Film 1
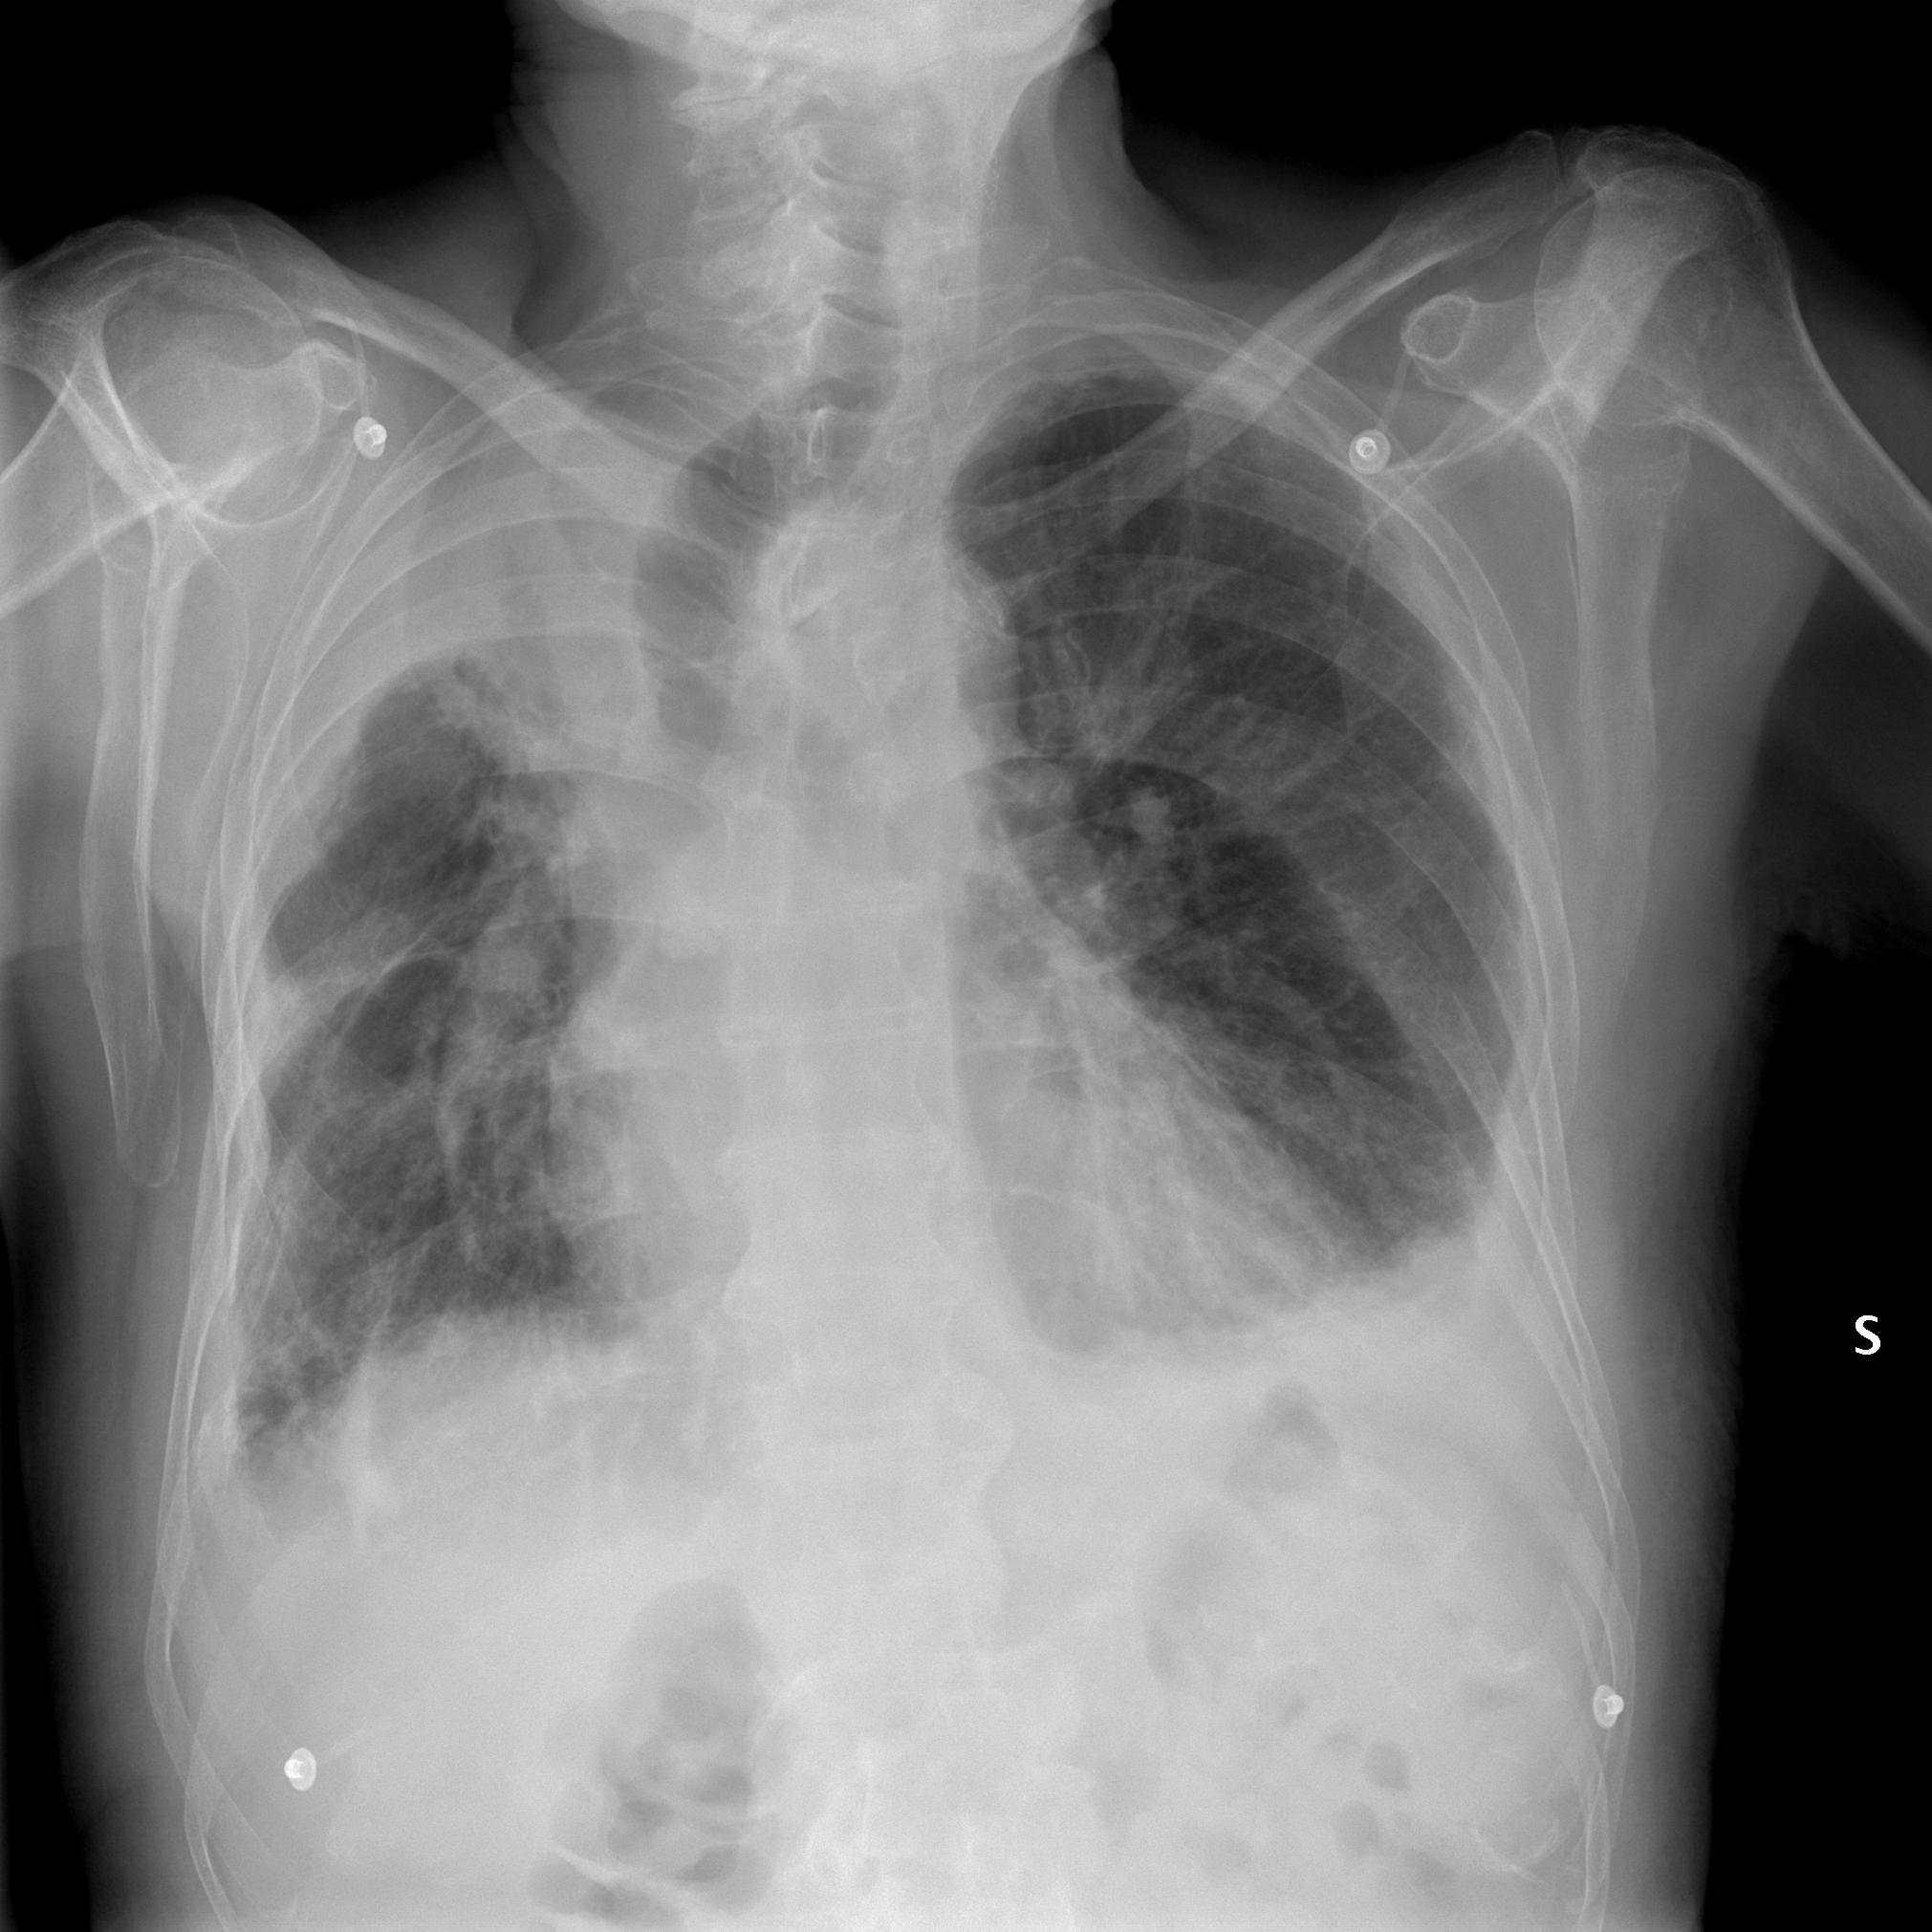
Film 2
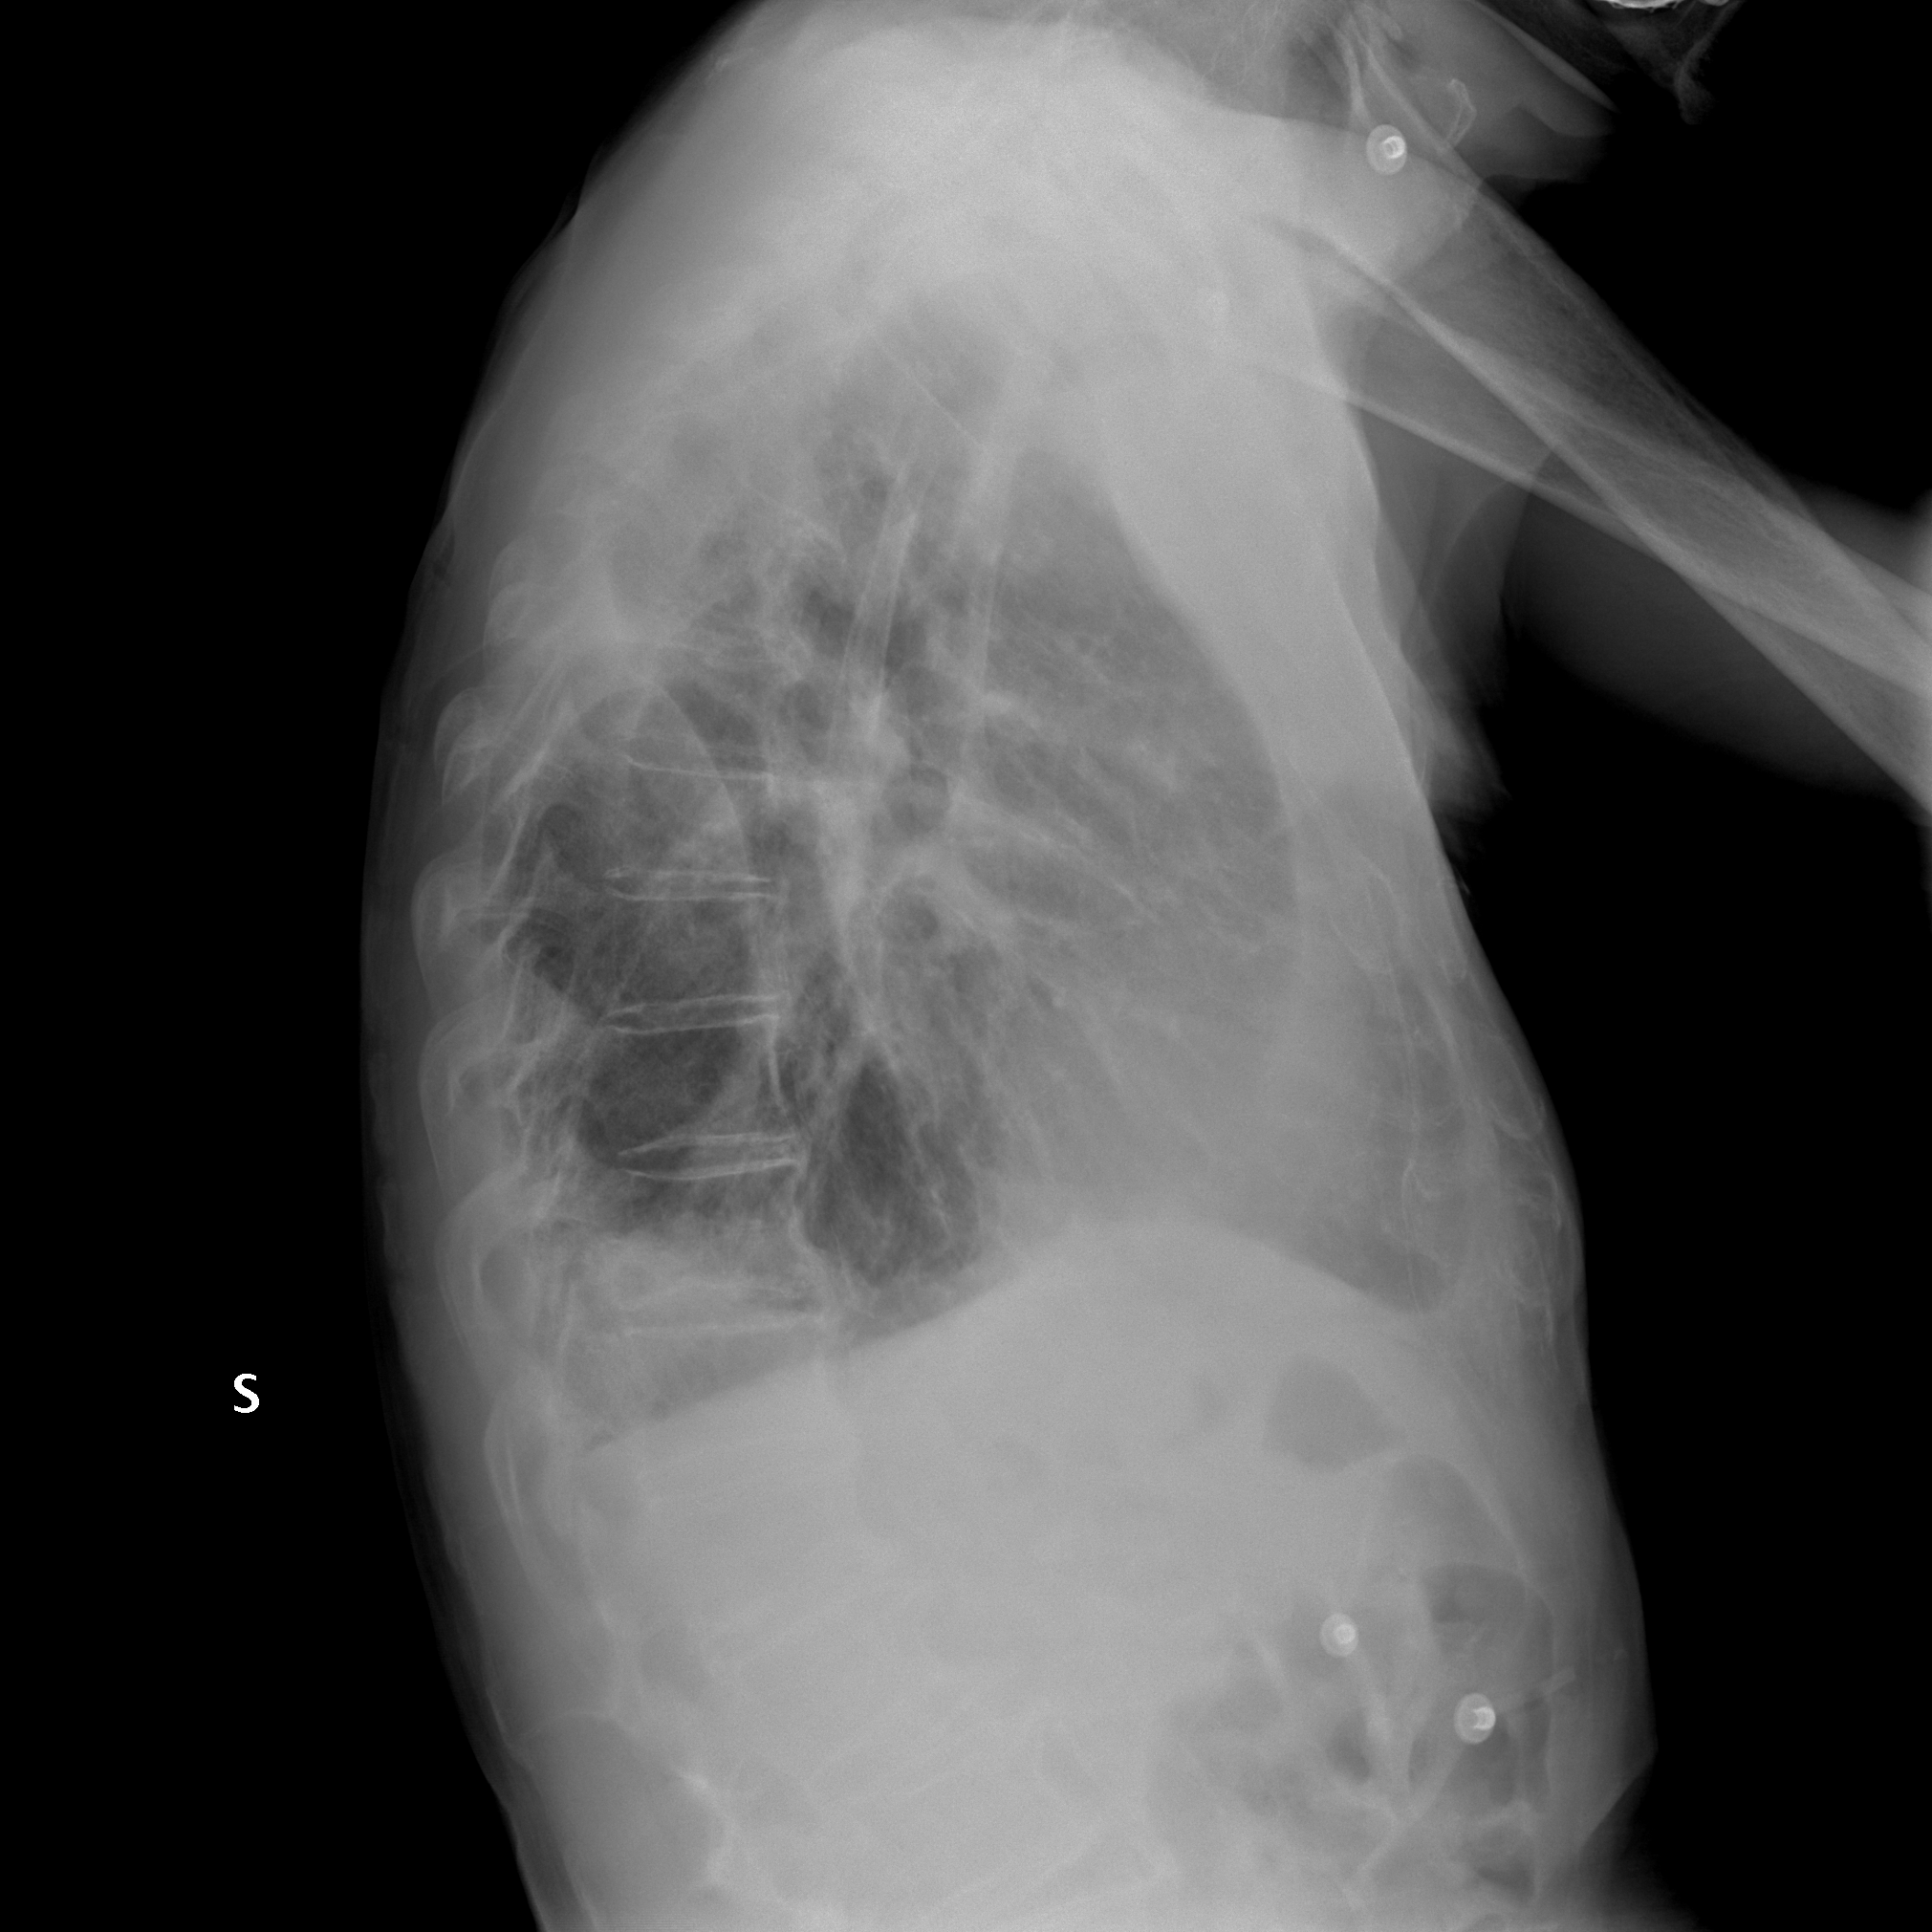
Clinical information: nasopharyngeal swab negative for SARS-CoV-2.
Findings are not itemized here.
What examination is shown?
Examination: chest radiography. Views: lateral (Film 2).
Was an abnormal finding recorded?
Yes. The examination was labelled abnormal.